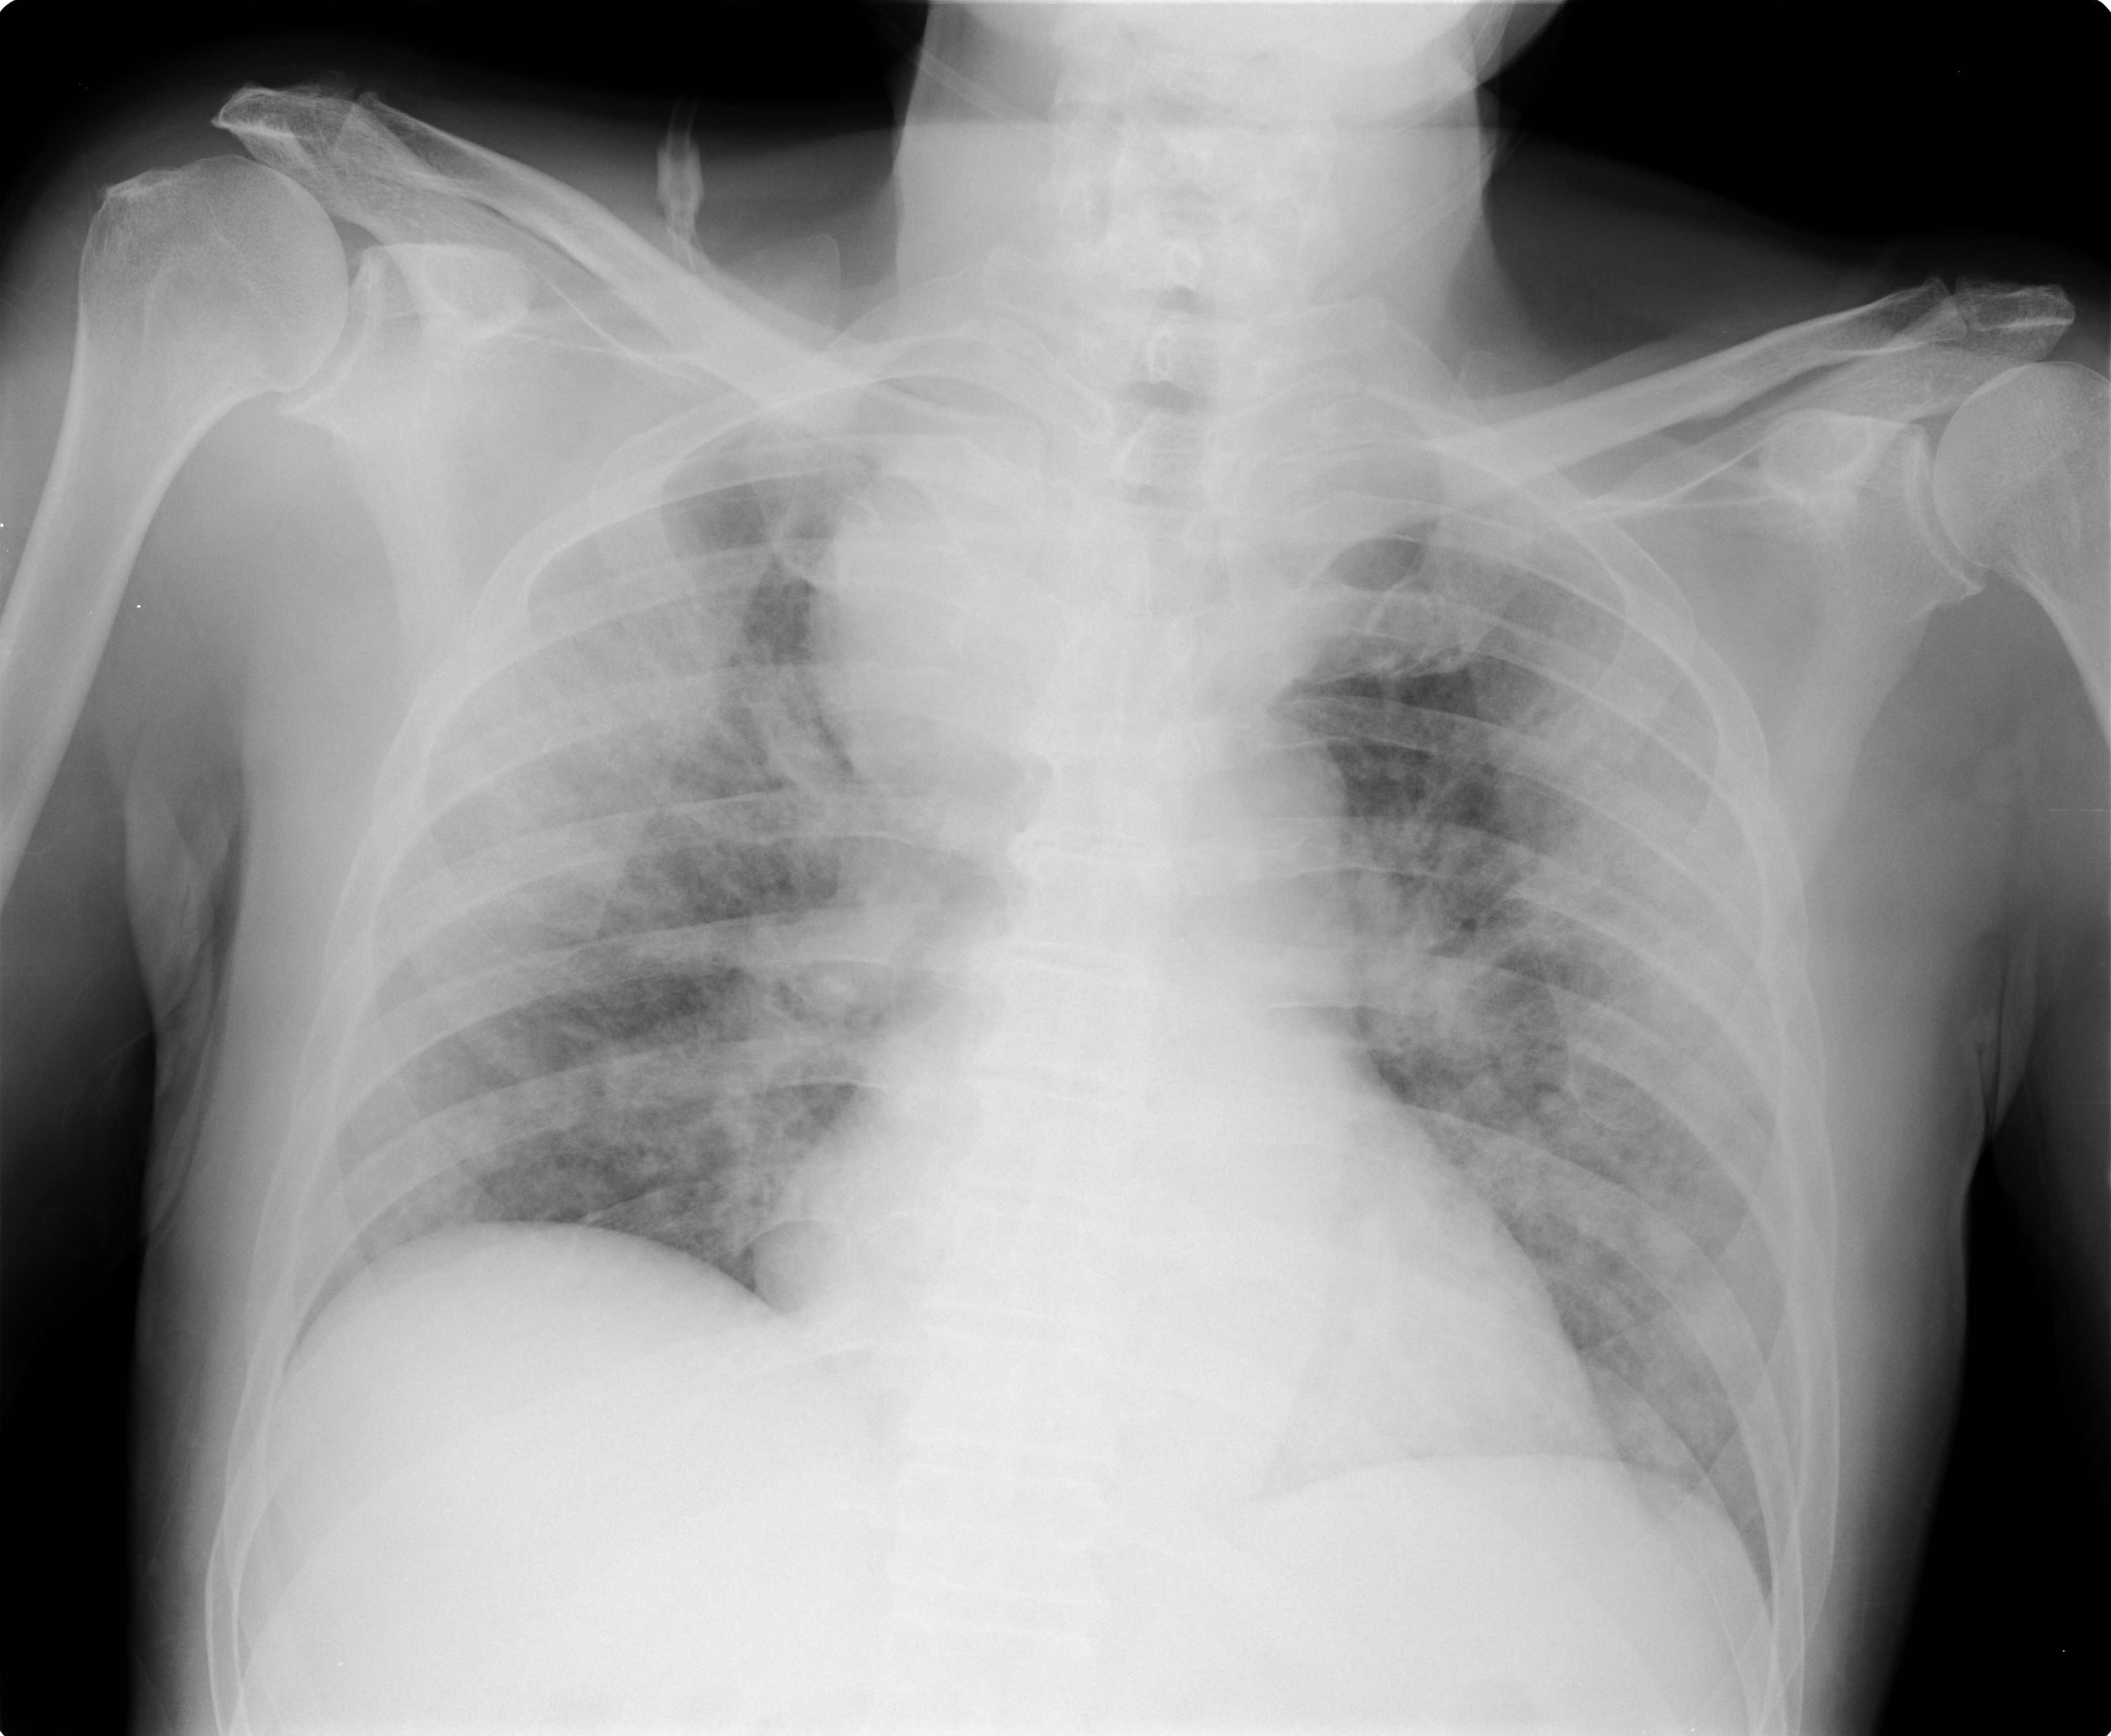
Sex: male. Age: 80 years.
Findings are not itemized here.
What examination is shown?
Plain film of the chest.
The nasopharyngeal swab was positive for SARS-CoV-2.
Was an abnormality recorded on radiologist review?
Yes. The examination was labelled abnormal by radiologists.